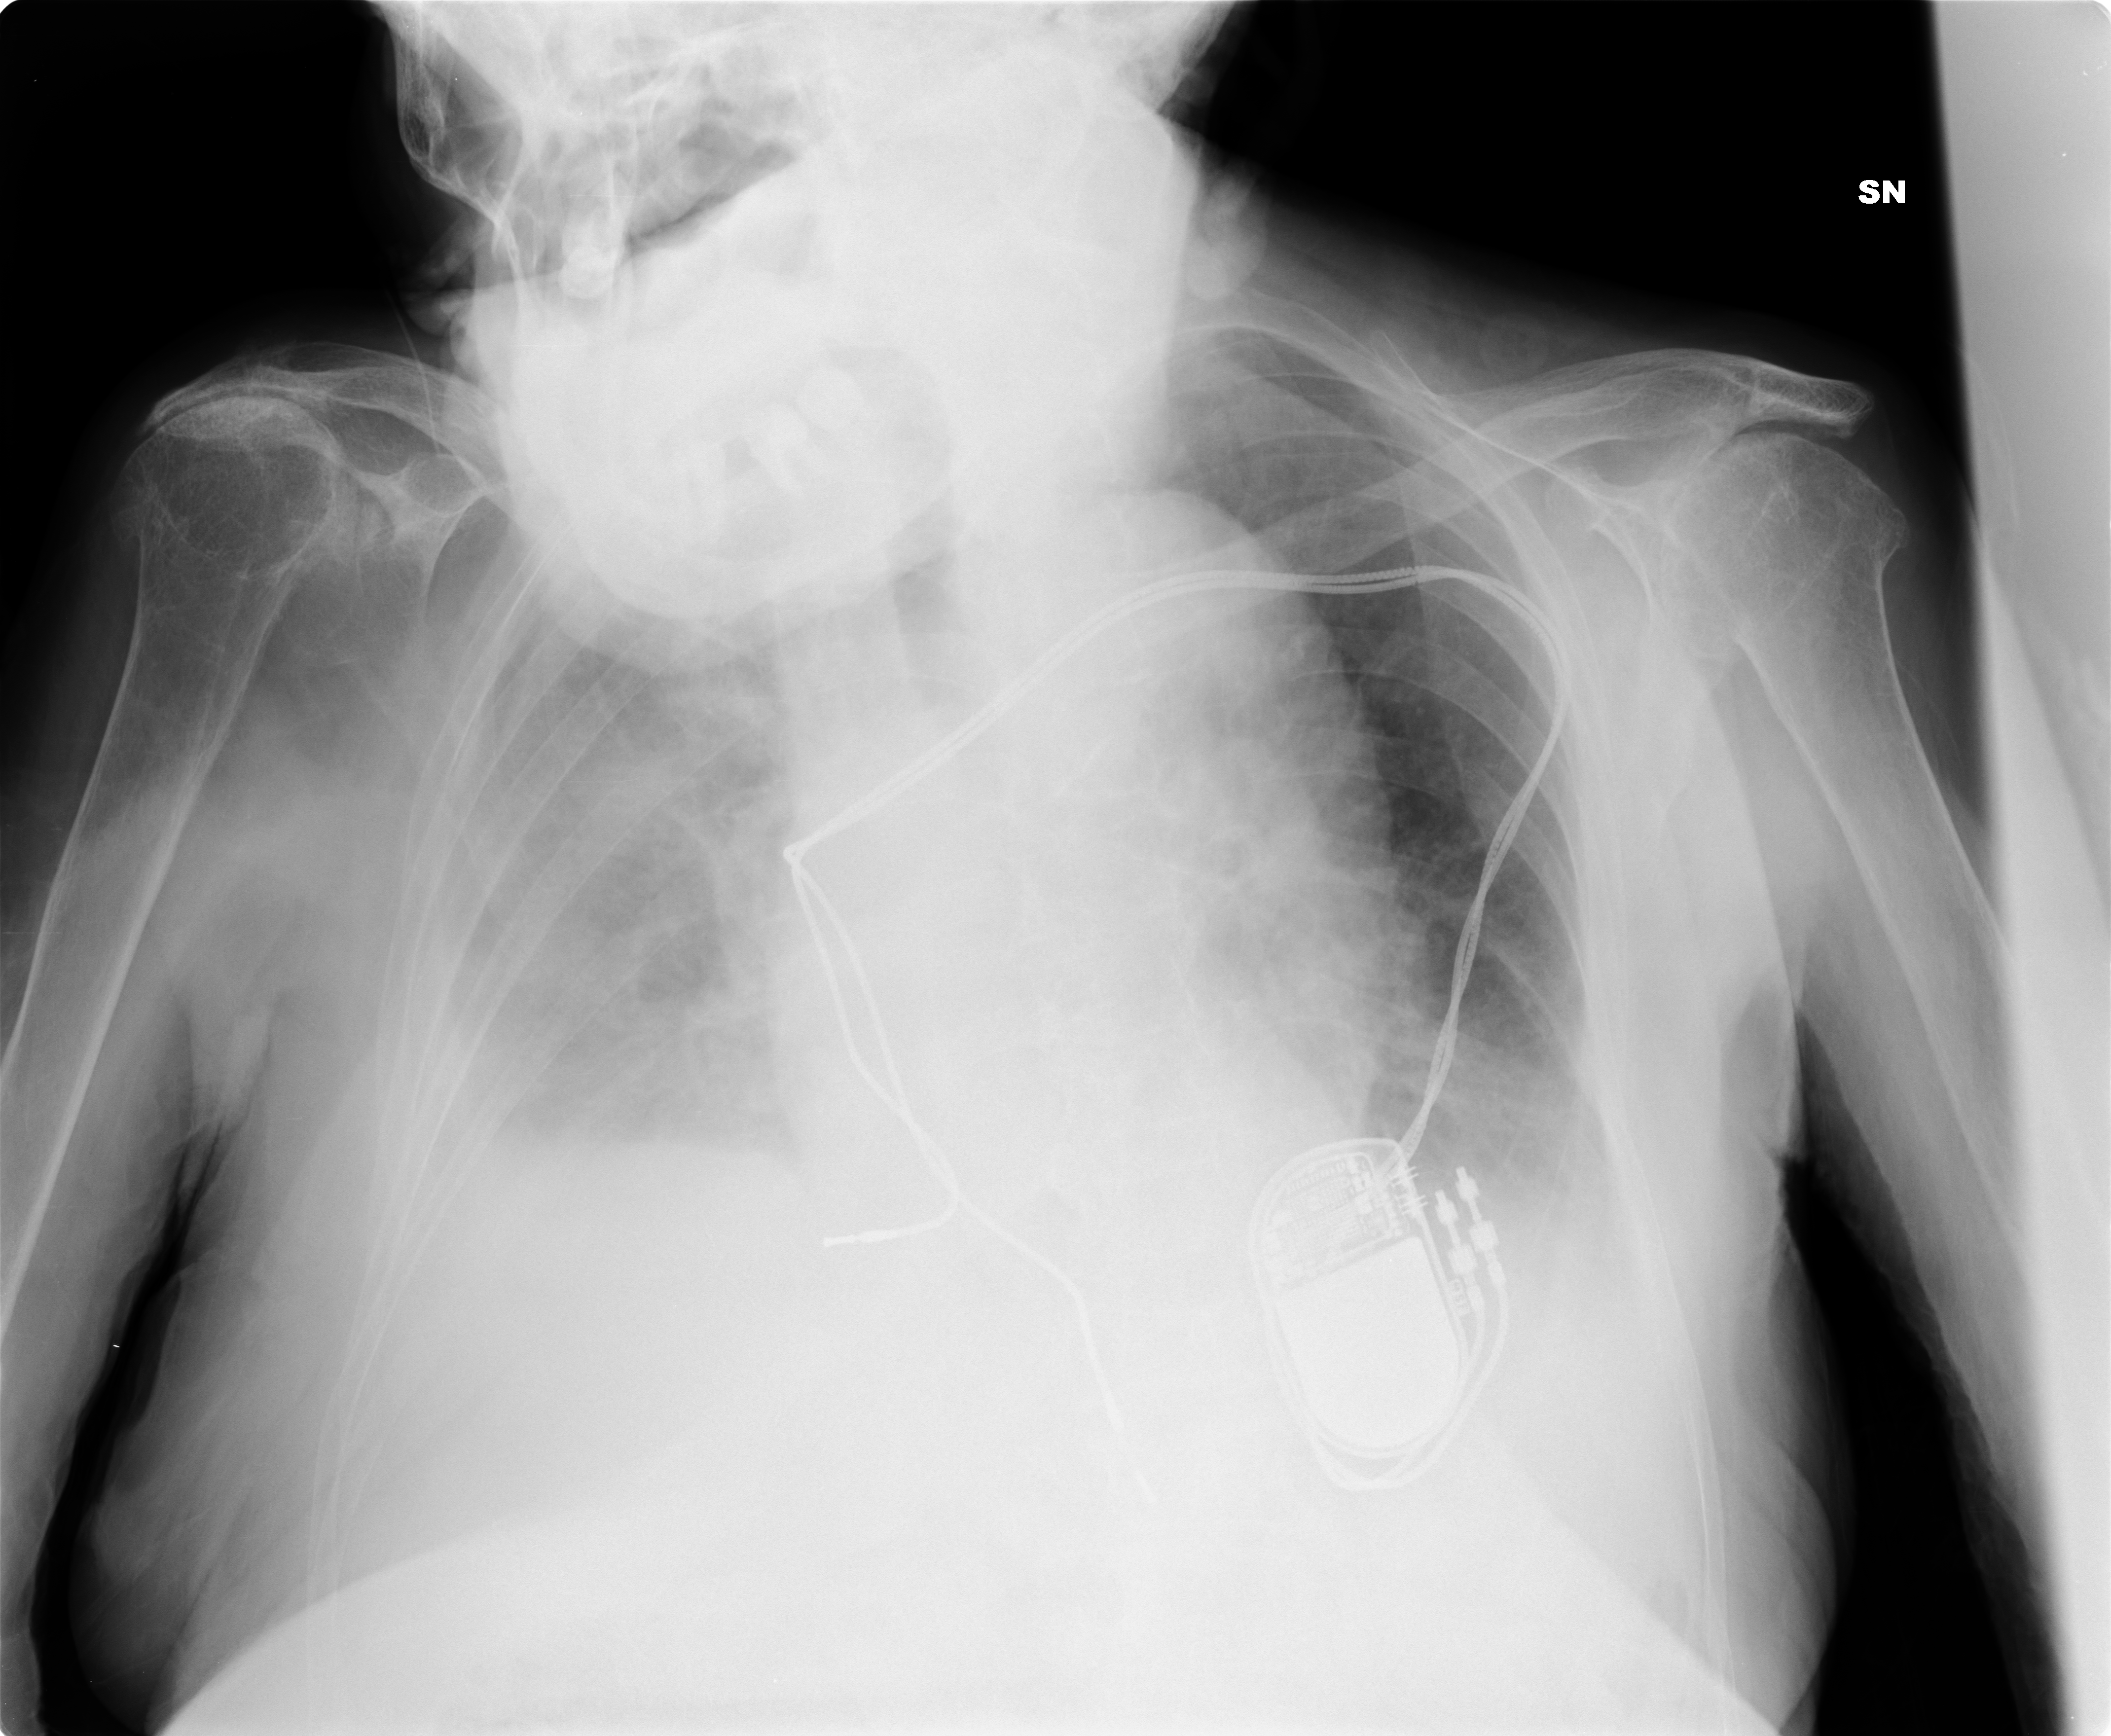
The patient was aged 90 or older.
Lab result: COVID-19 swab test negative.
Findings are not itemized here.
Examination: chest radiograph
Sex: female
Radiologist review: abnormal finding present